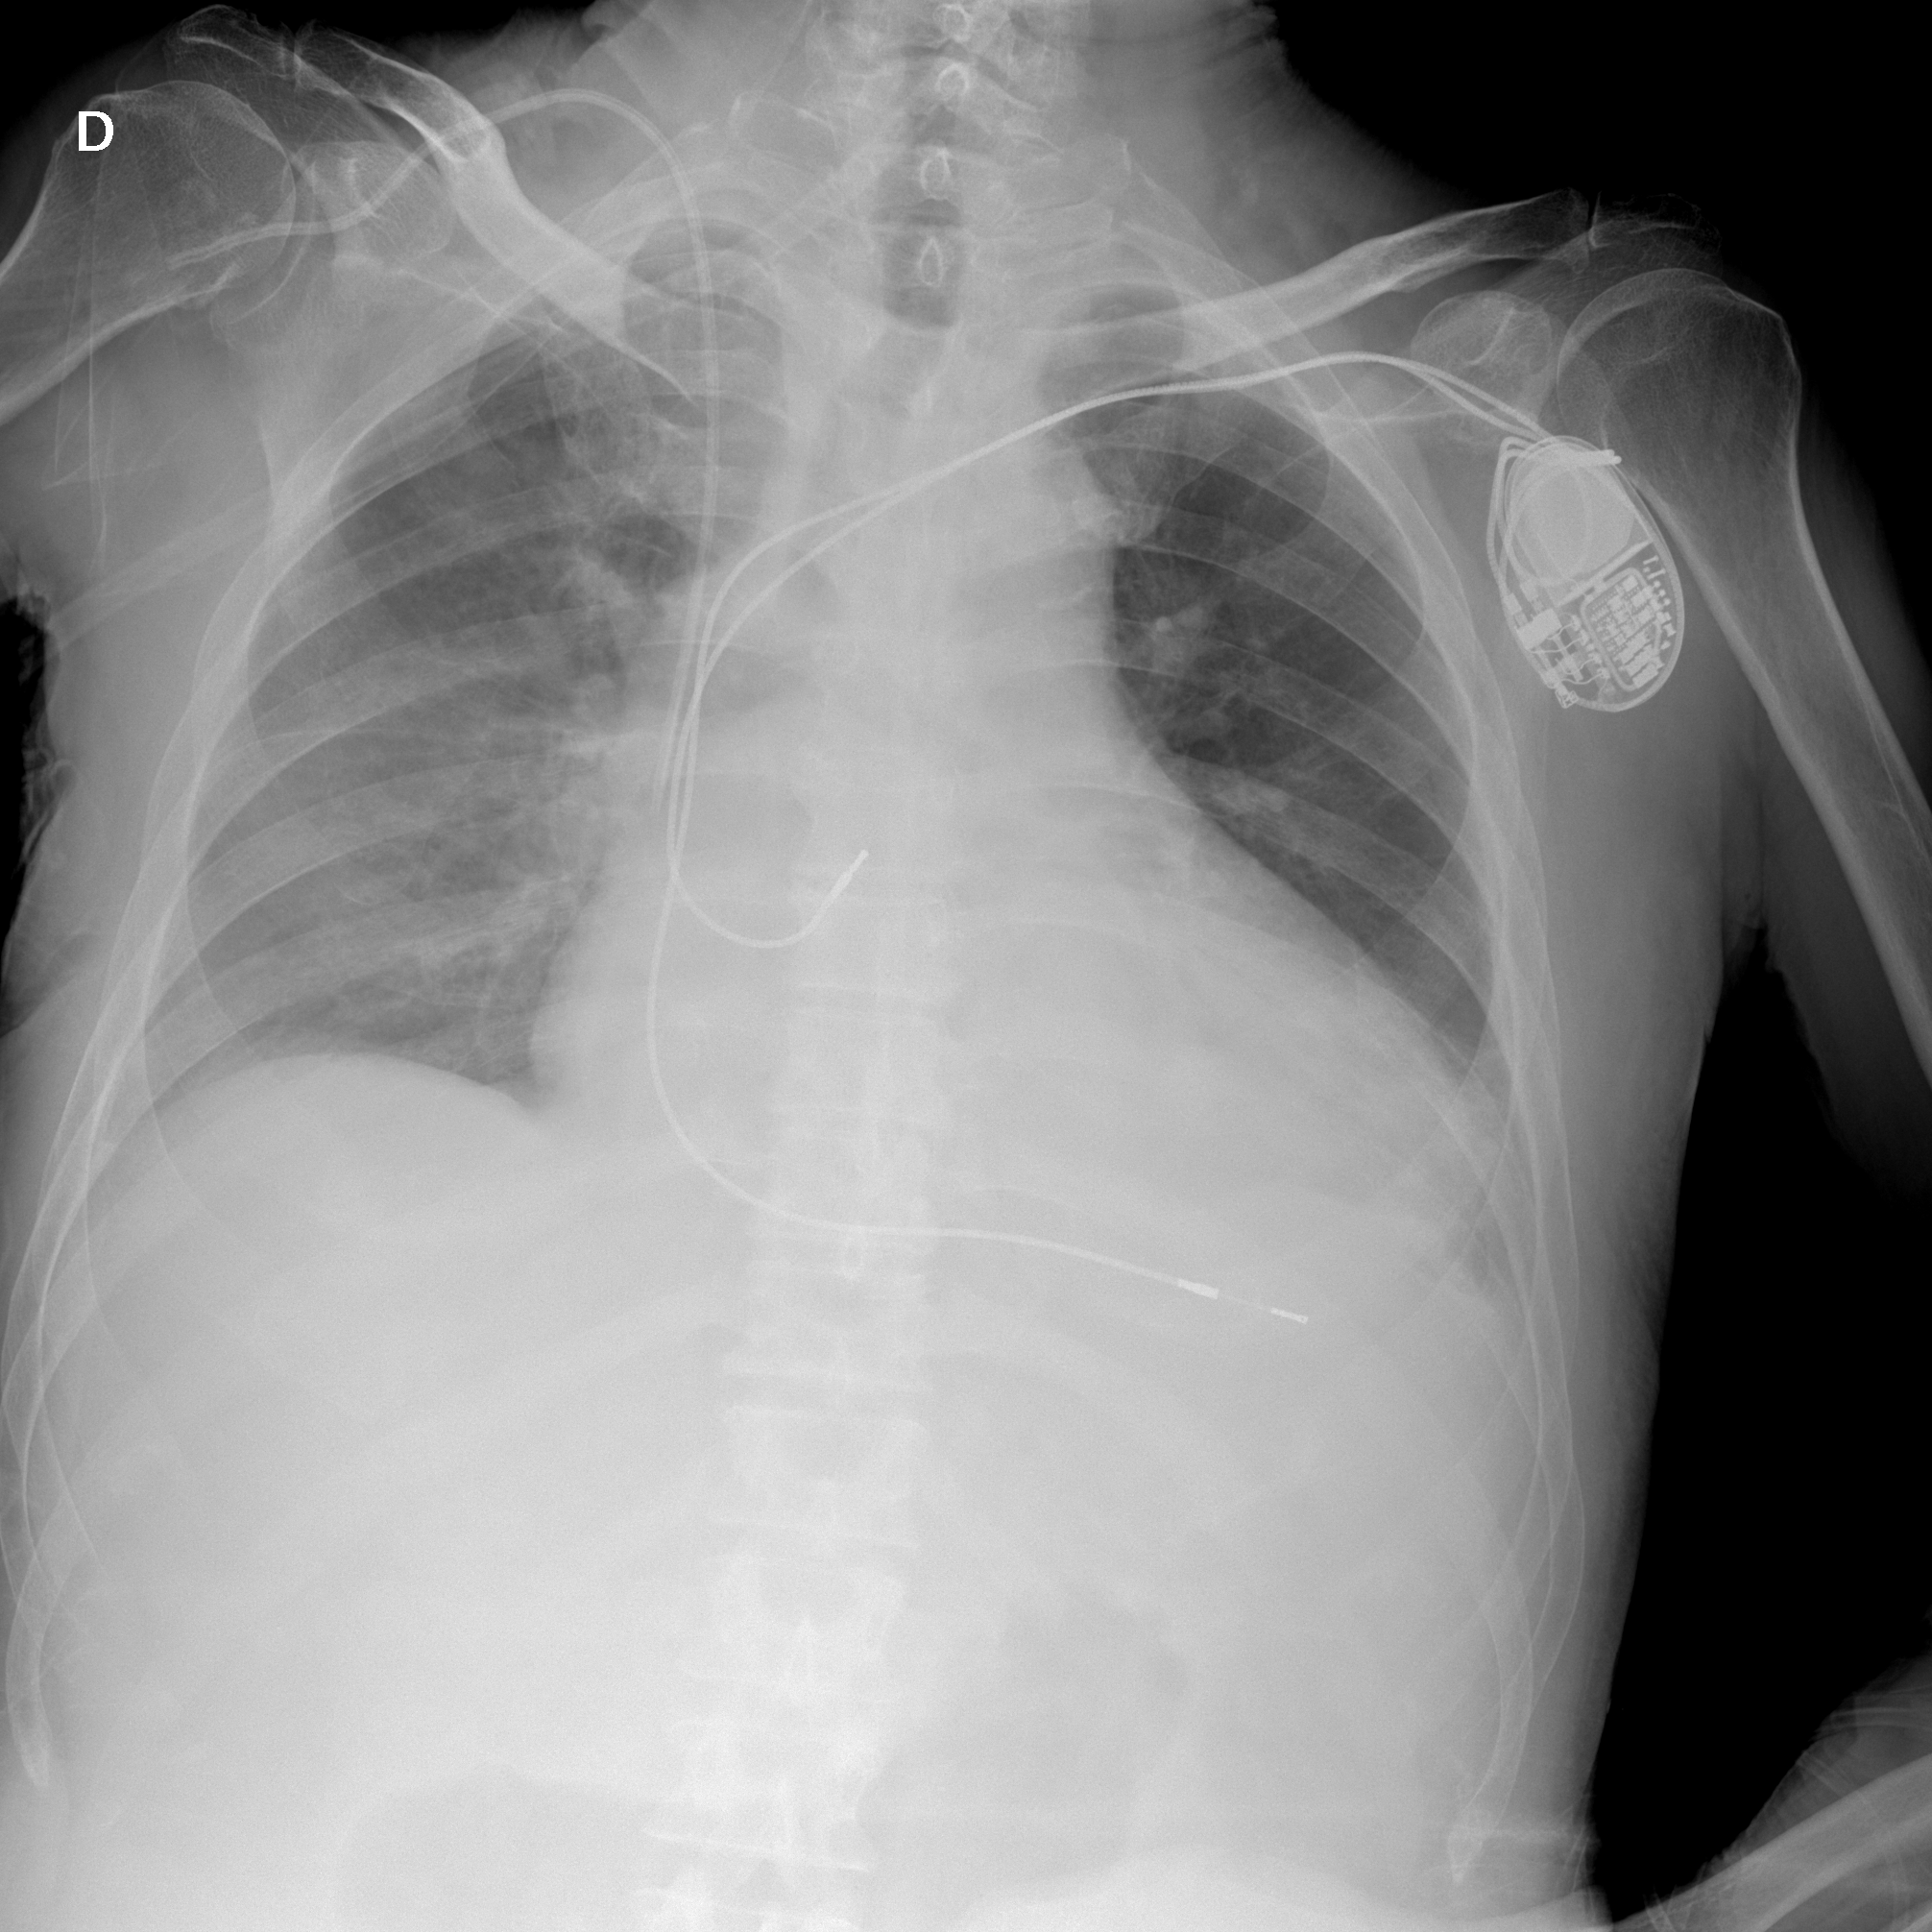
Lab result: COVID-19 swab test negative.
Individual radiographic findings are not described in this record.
Examination: chest radiograph, single anteroposterior (AP) view.
An abnormal finding was recorded.